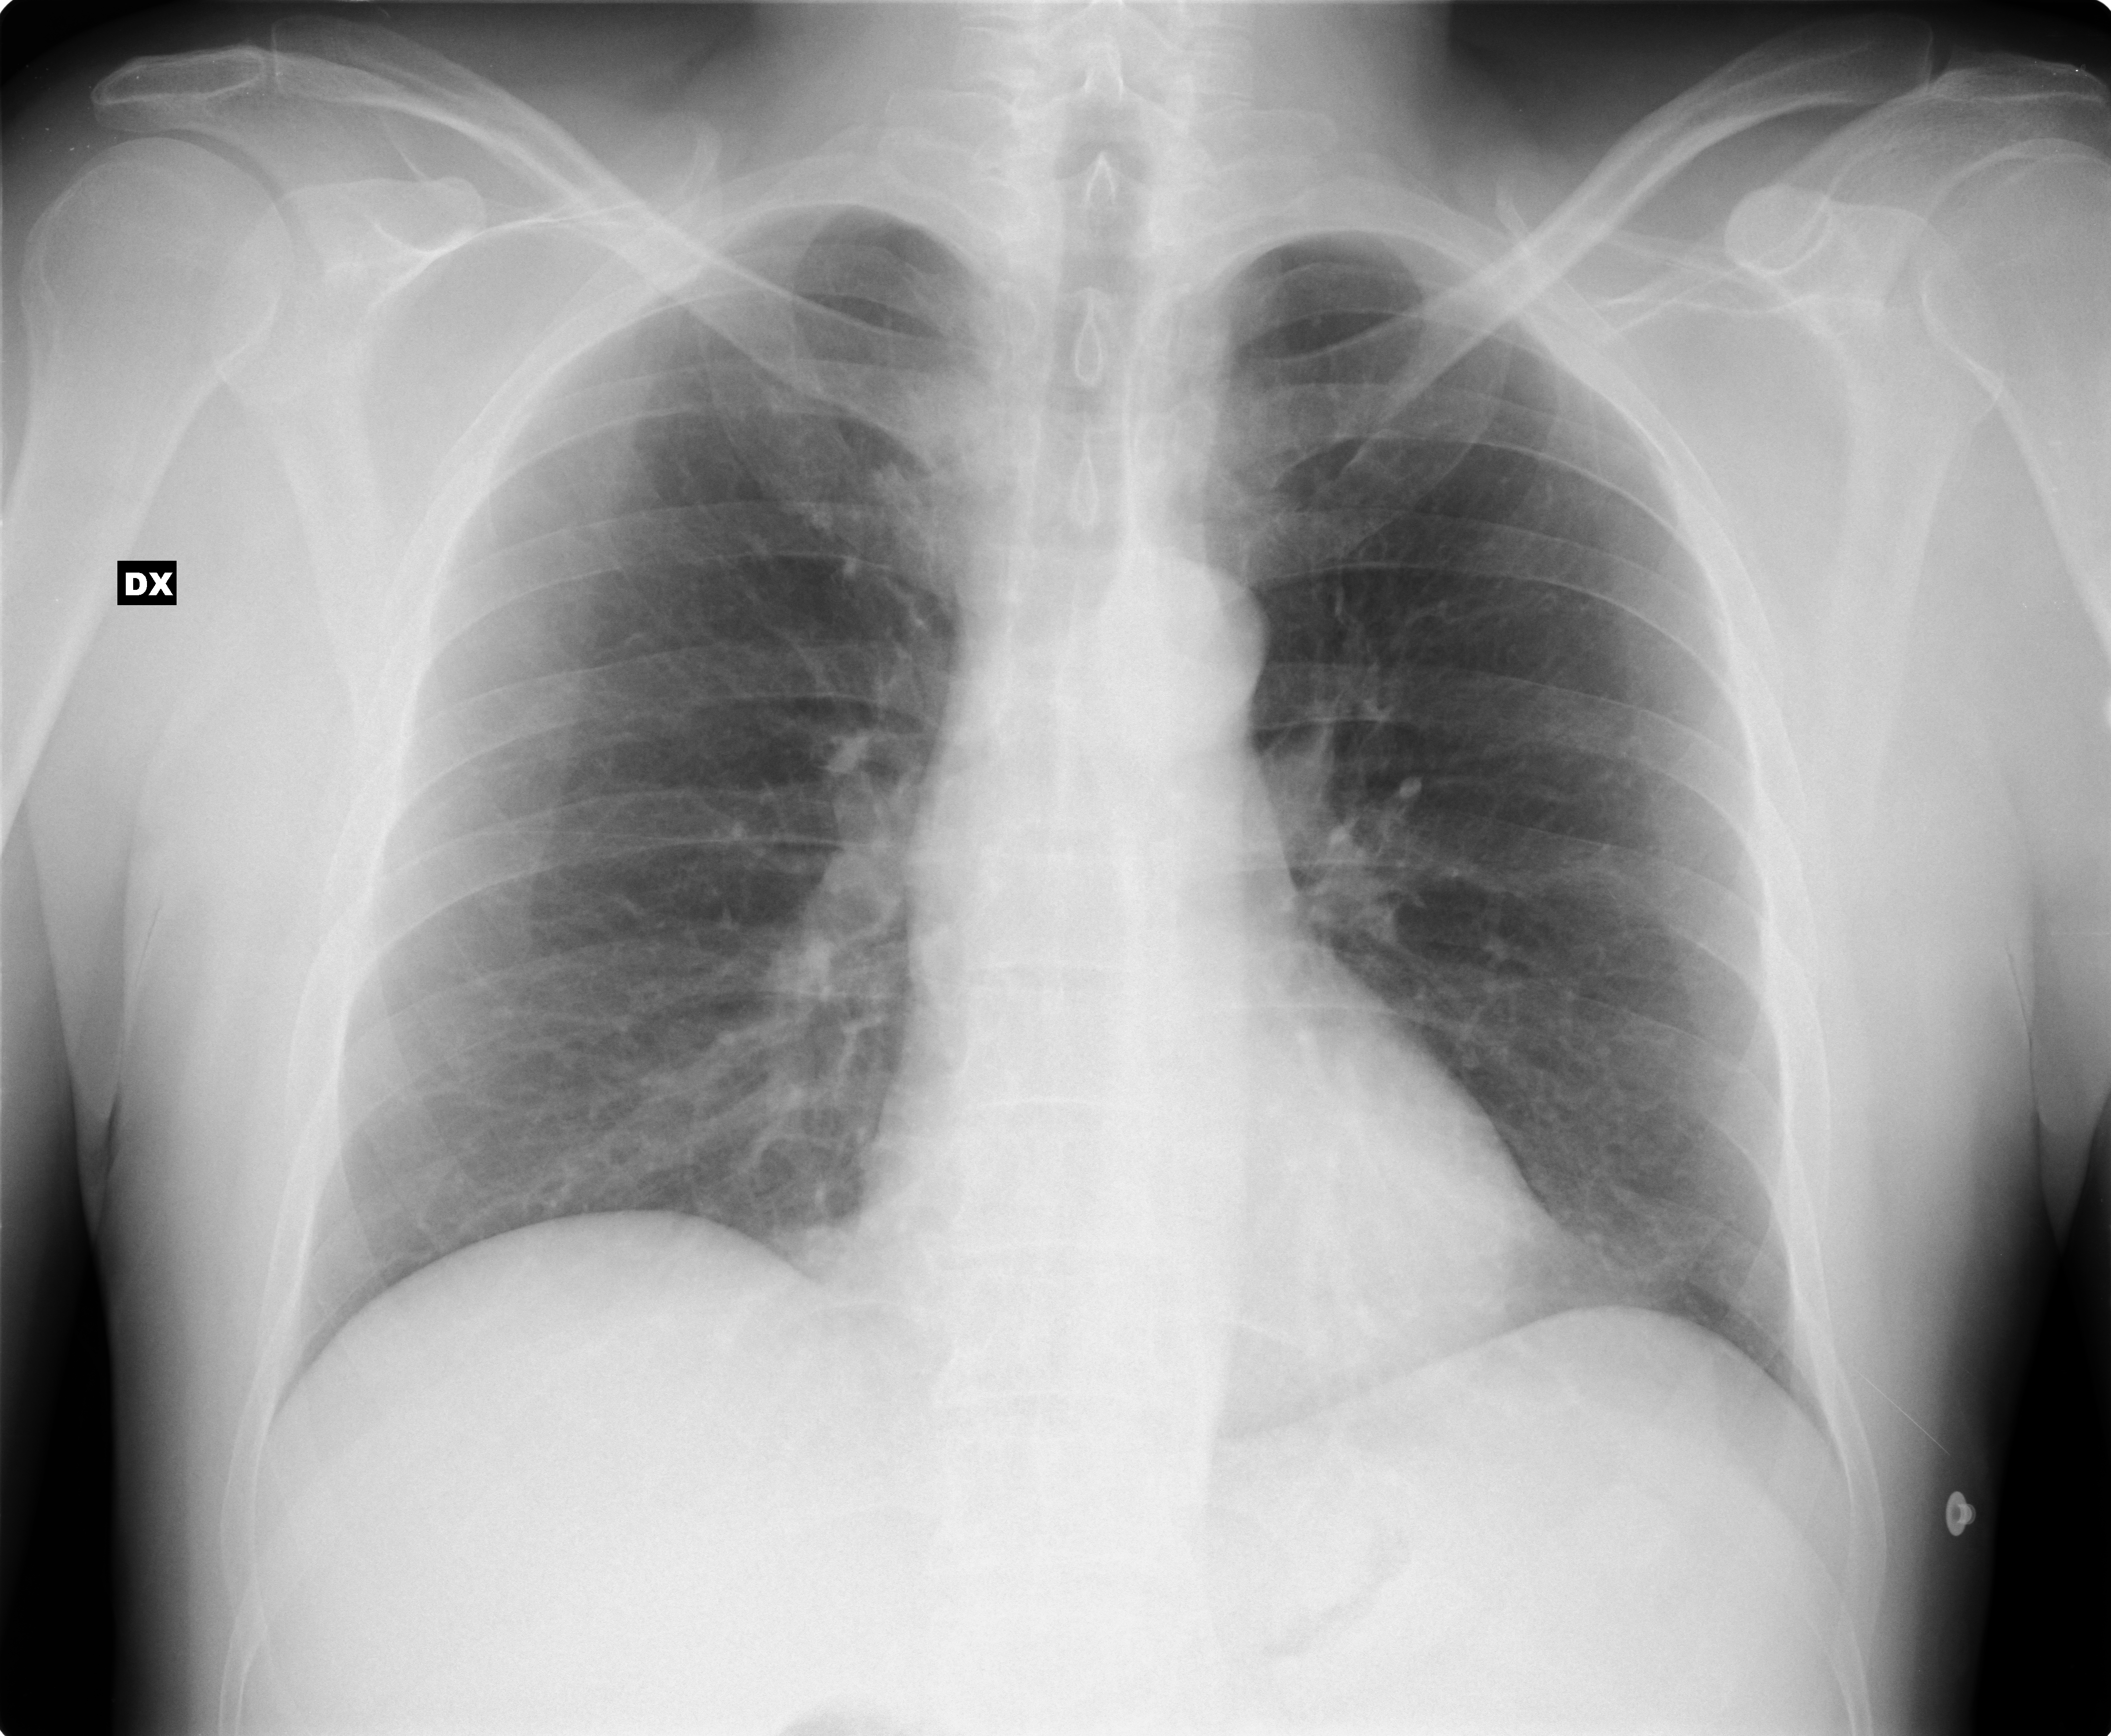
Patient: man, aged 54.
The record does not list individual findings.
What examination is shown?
This is a radiograph of the chest.
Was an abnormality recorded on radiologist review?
No. Review by radiologists found no apparent lung pathology.
A nasopharyngeal swab did not detect SARS-CoV-2 in this patient.